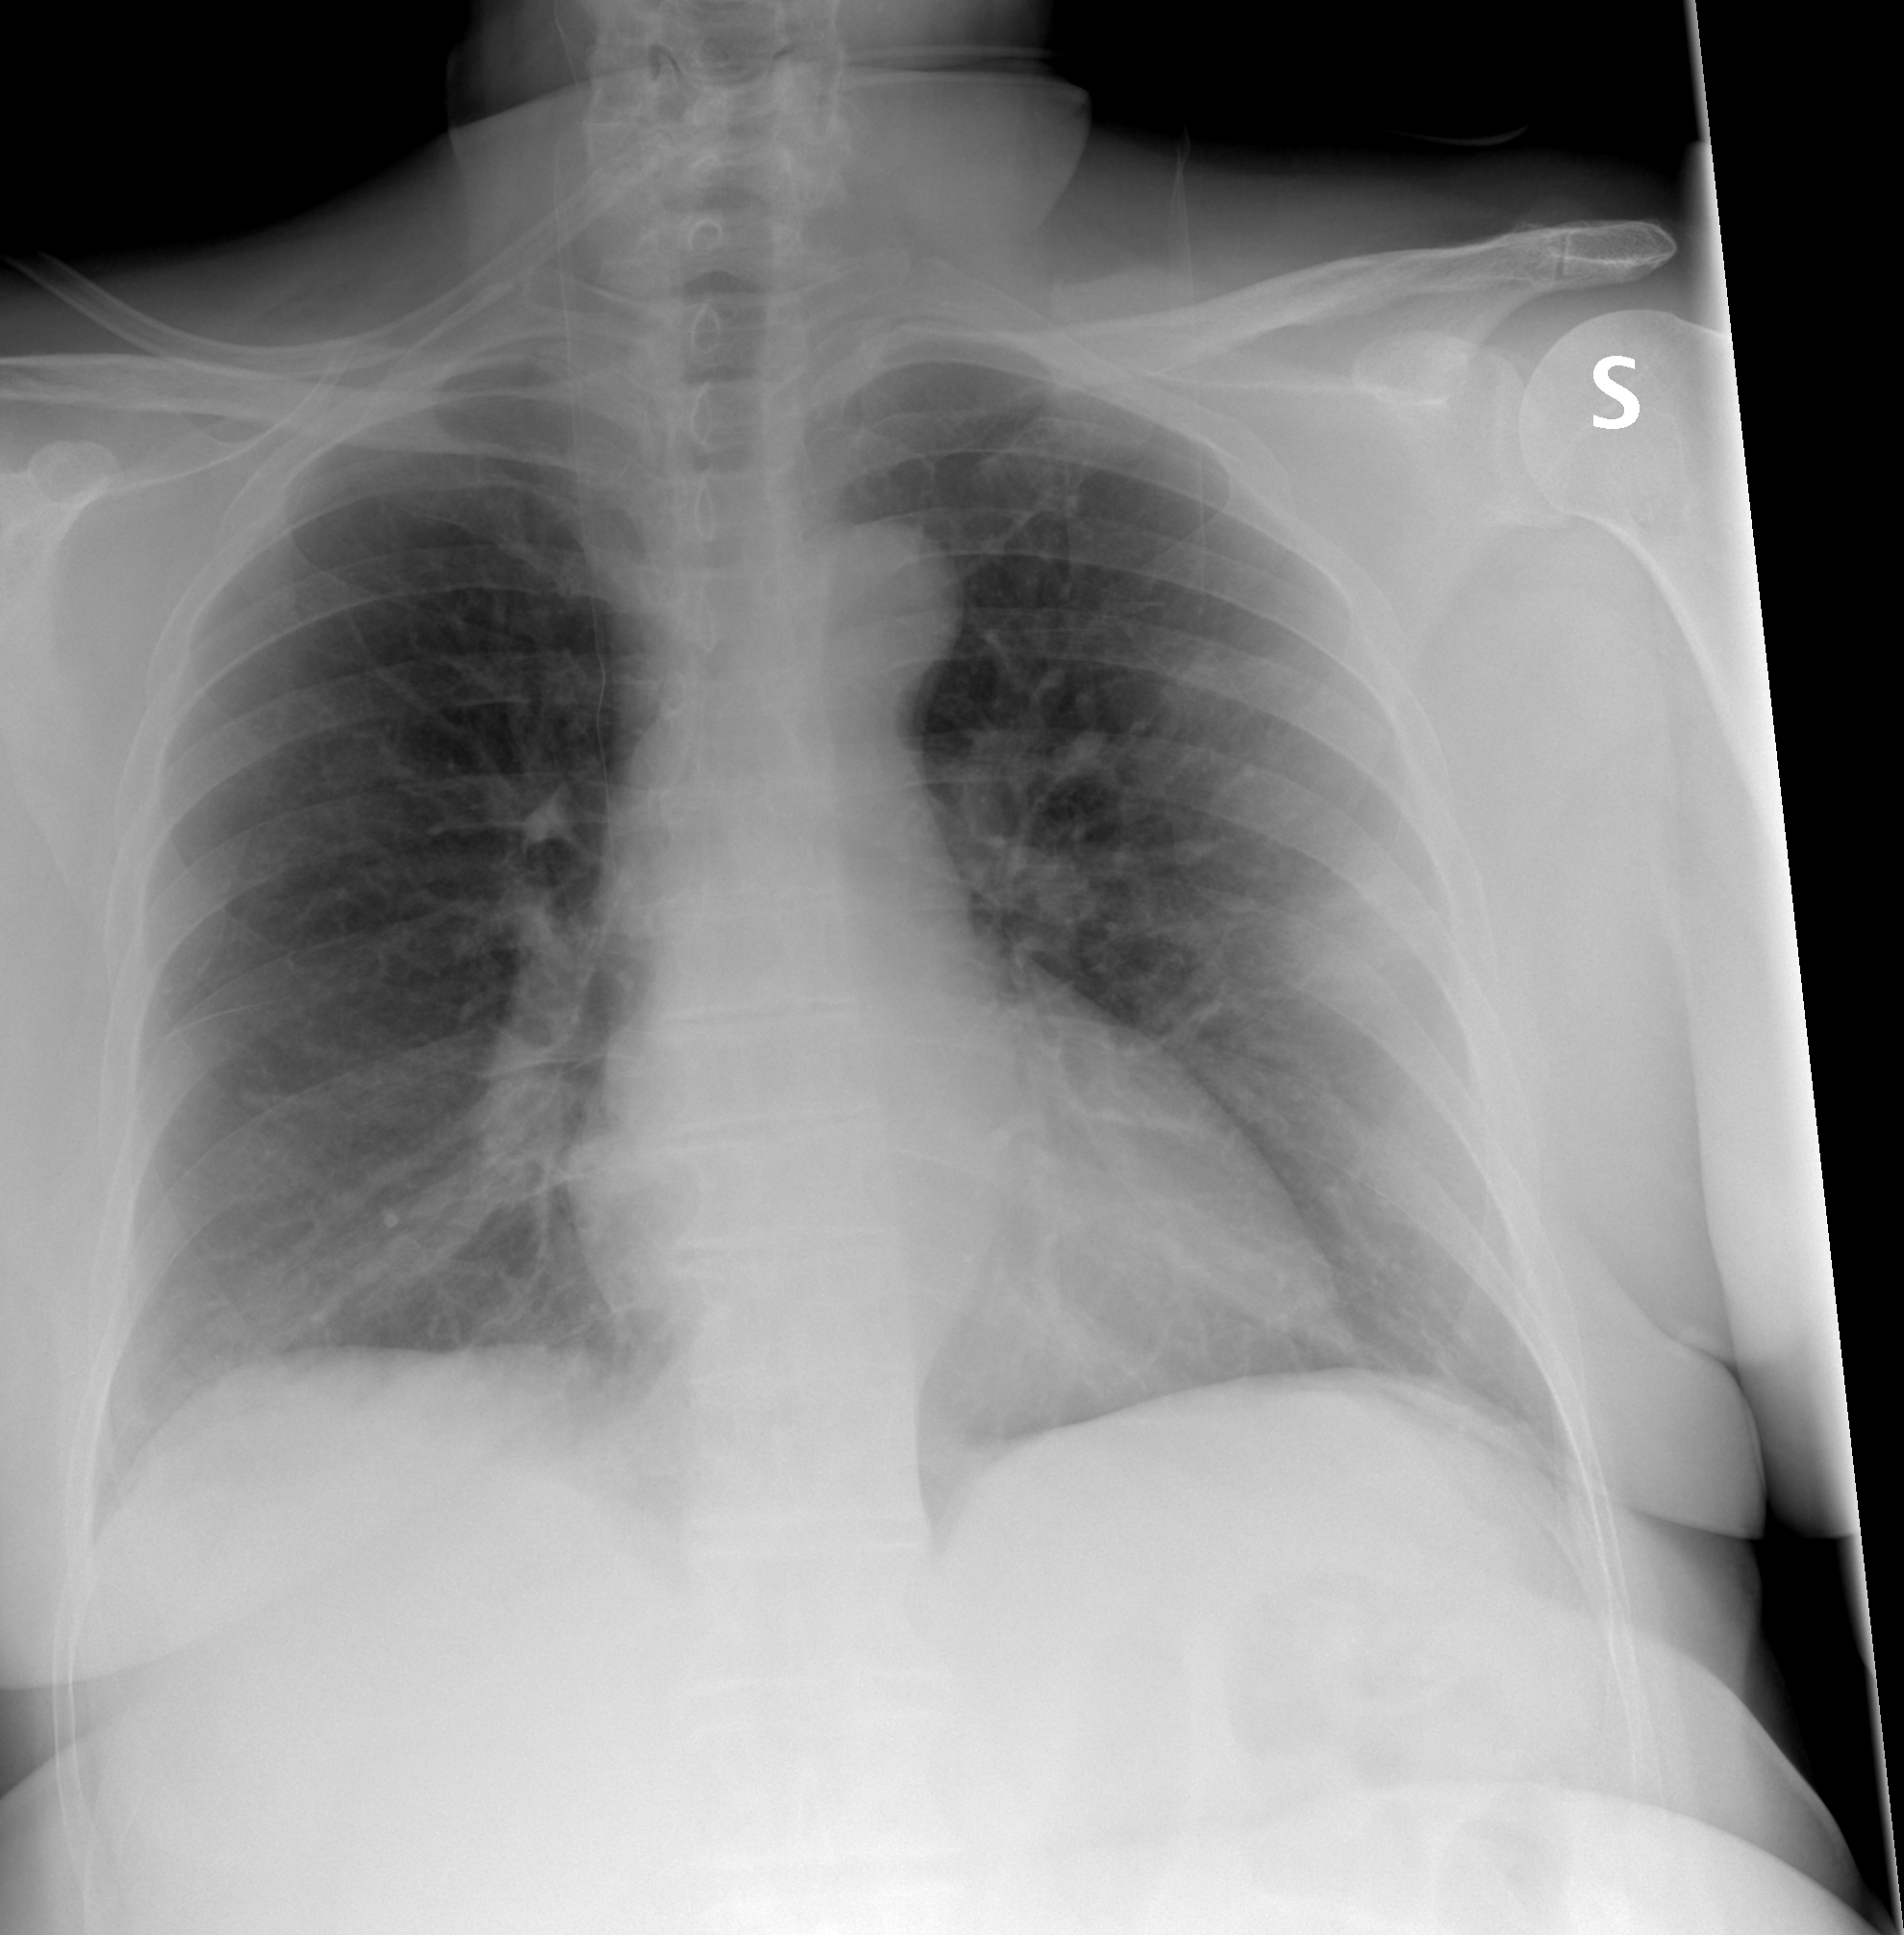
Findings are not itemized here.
Chest X-ray, AP (anteroposterior) projection.
COVID-19 swab result:
Positive (virus detected).